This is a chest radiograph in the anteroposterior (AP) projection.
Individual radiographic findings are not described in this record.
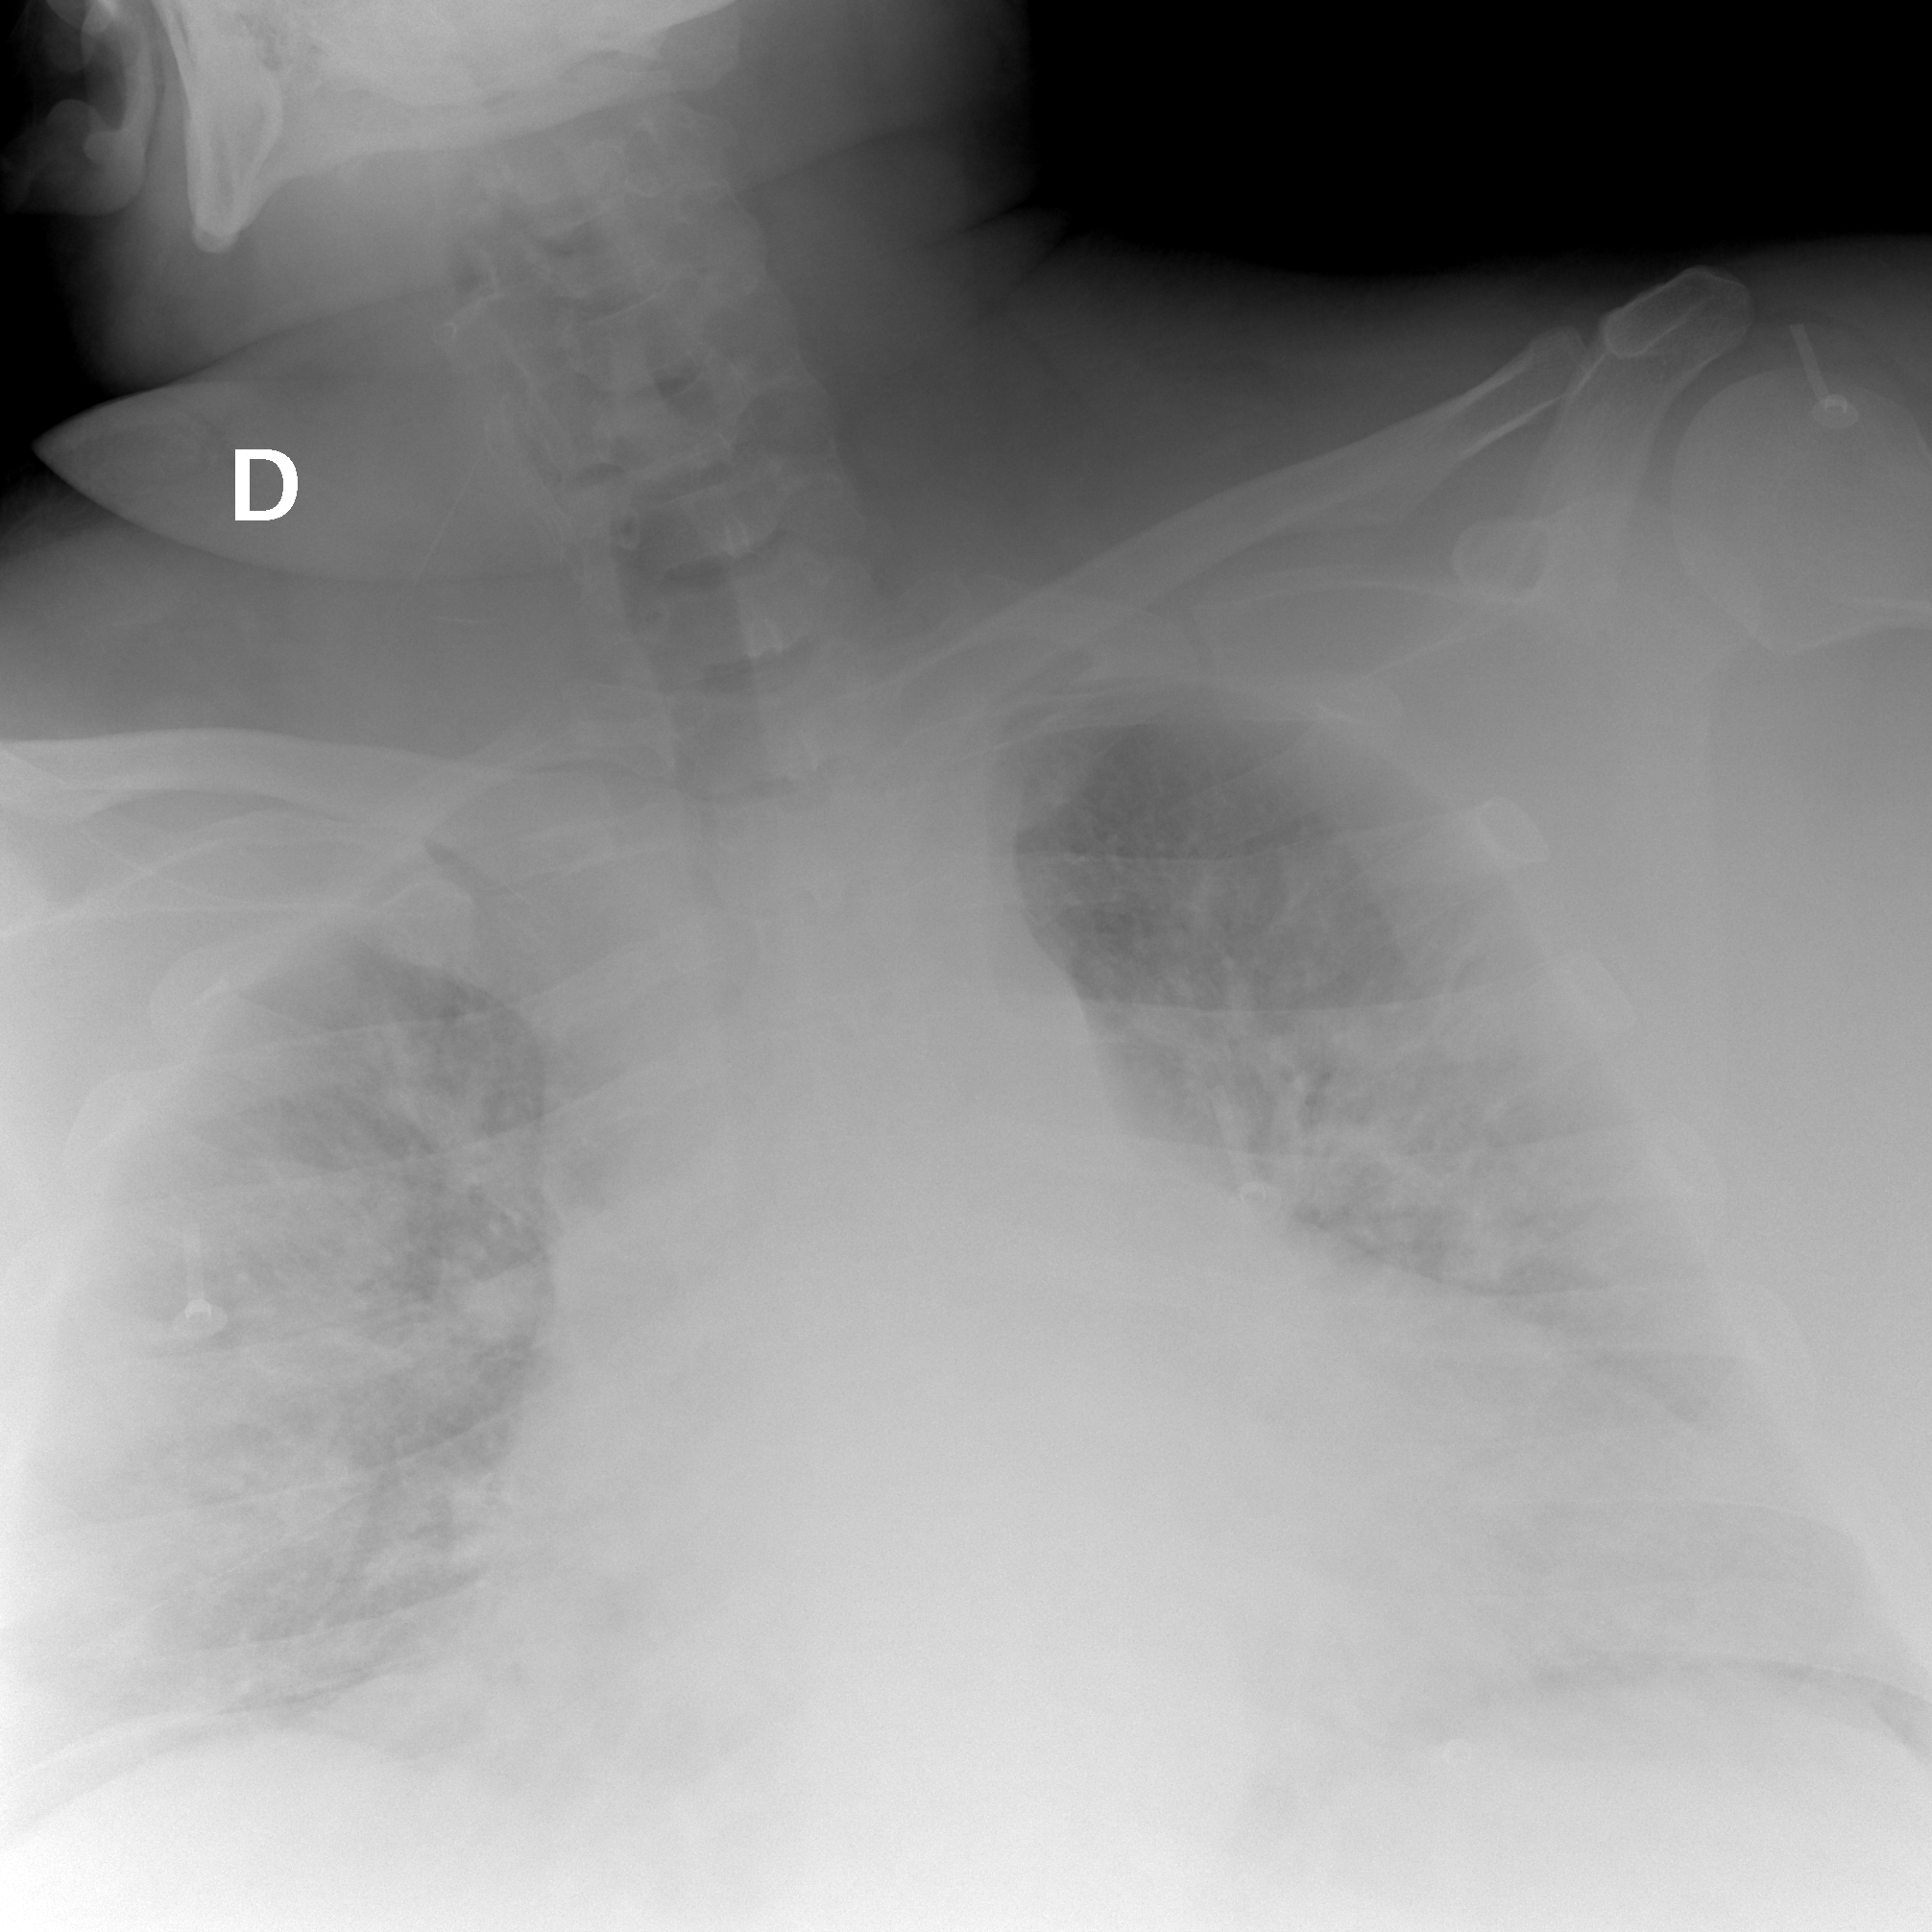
The patient's COVID-19 swab test came back positive.